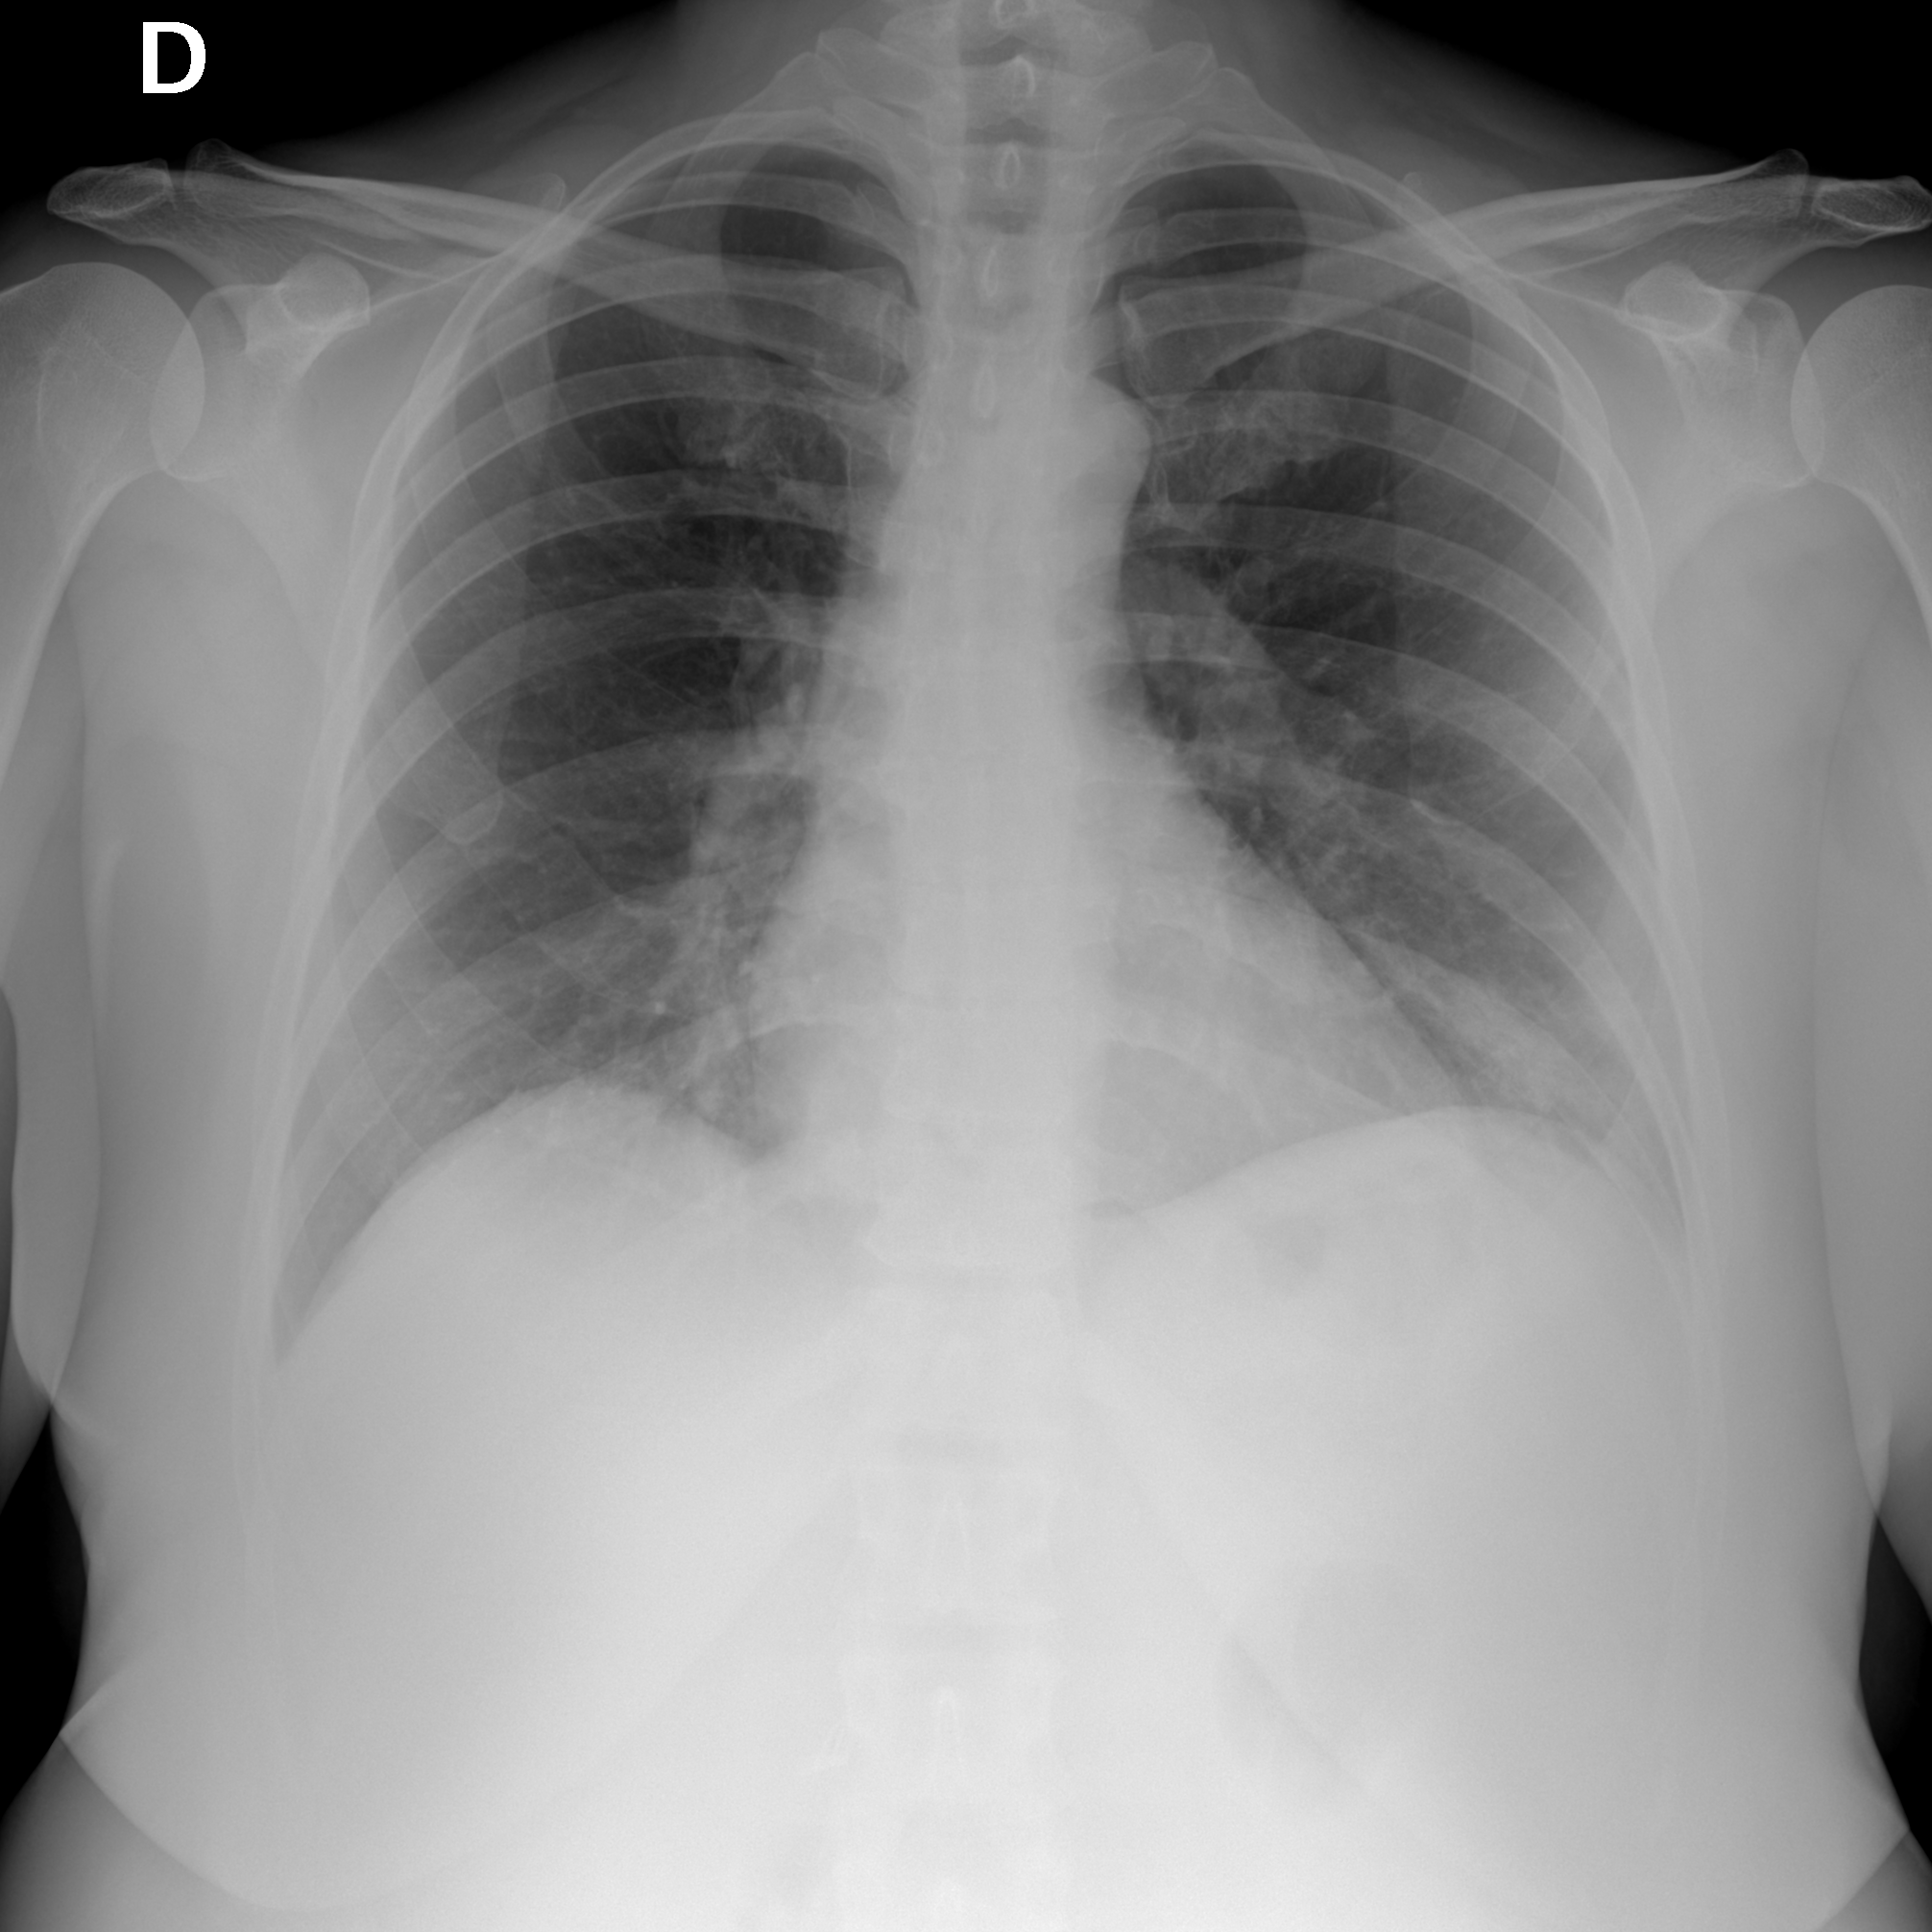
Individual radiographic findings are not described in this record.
Study: chest radiograph
SARS-CoV-2 swab result: positive (virus detected)